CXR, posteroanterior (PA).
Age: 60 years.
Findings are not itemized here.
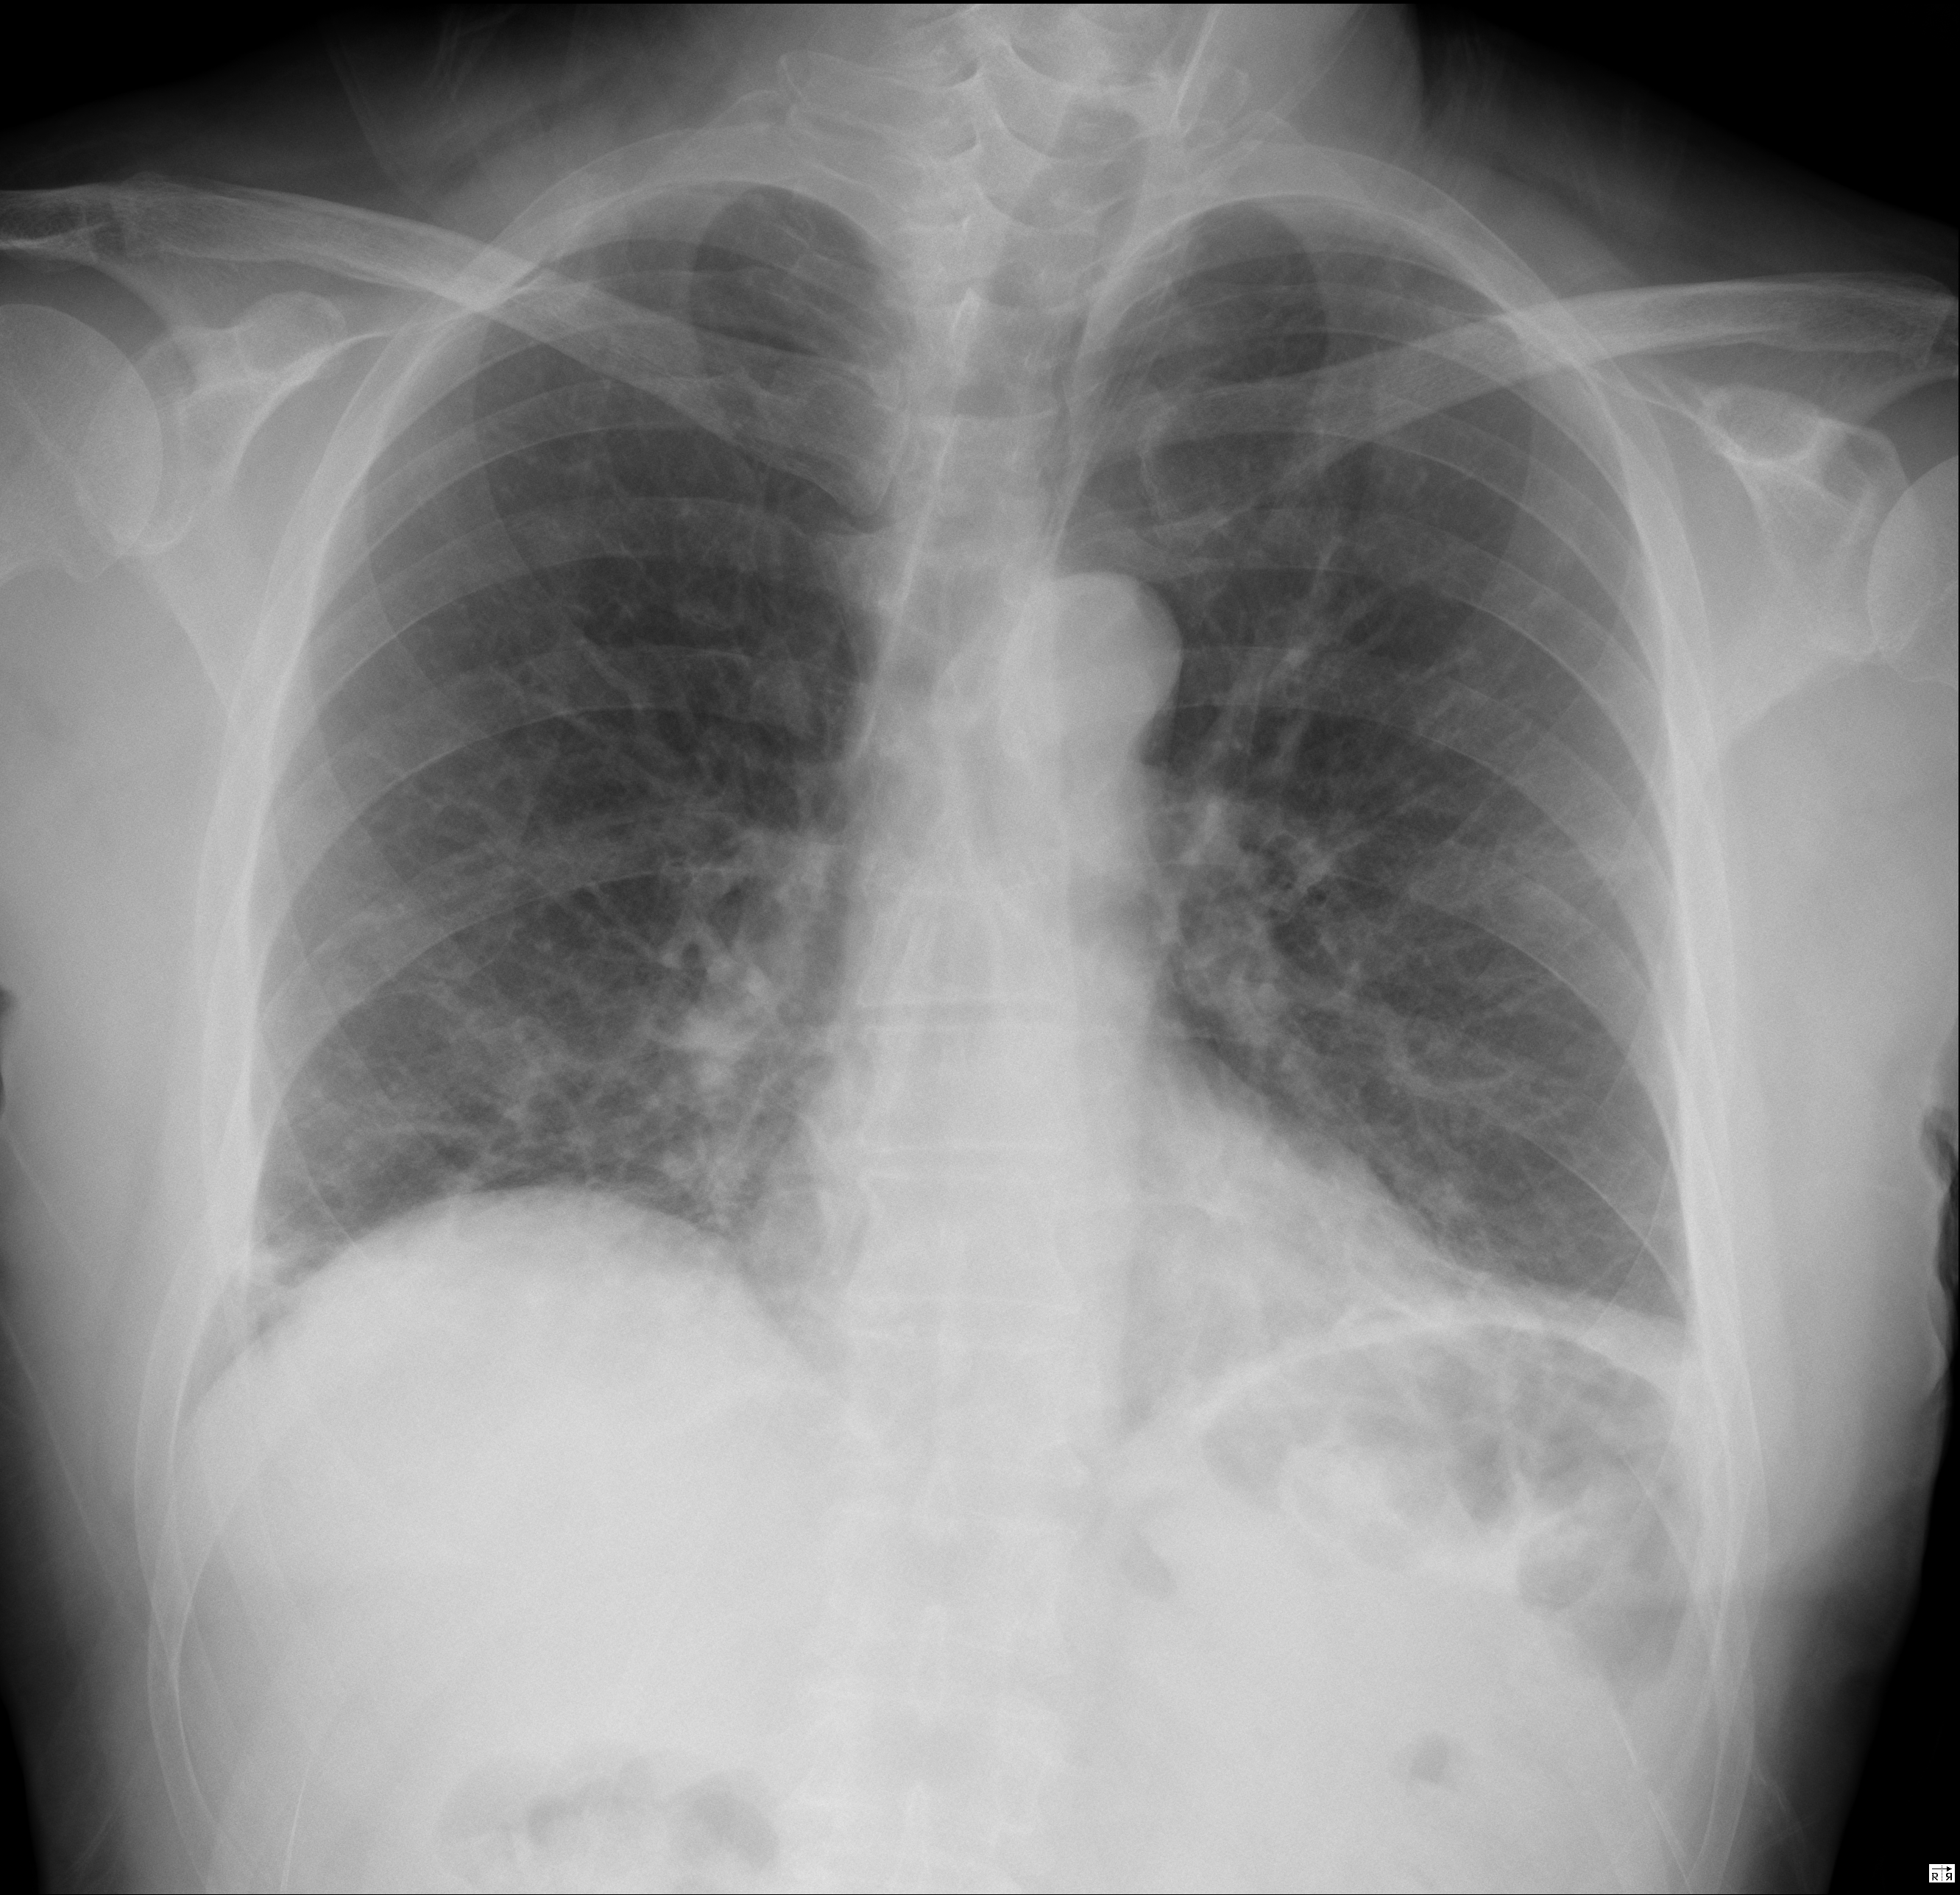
Sex: male
COVID-19 swab: positive (virus detected)